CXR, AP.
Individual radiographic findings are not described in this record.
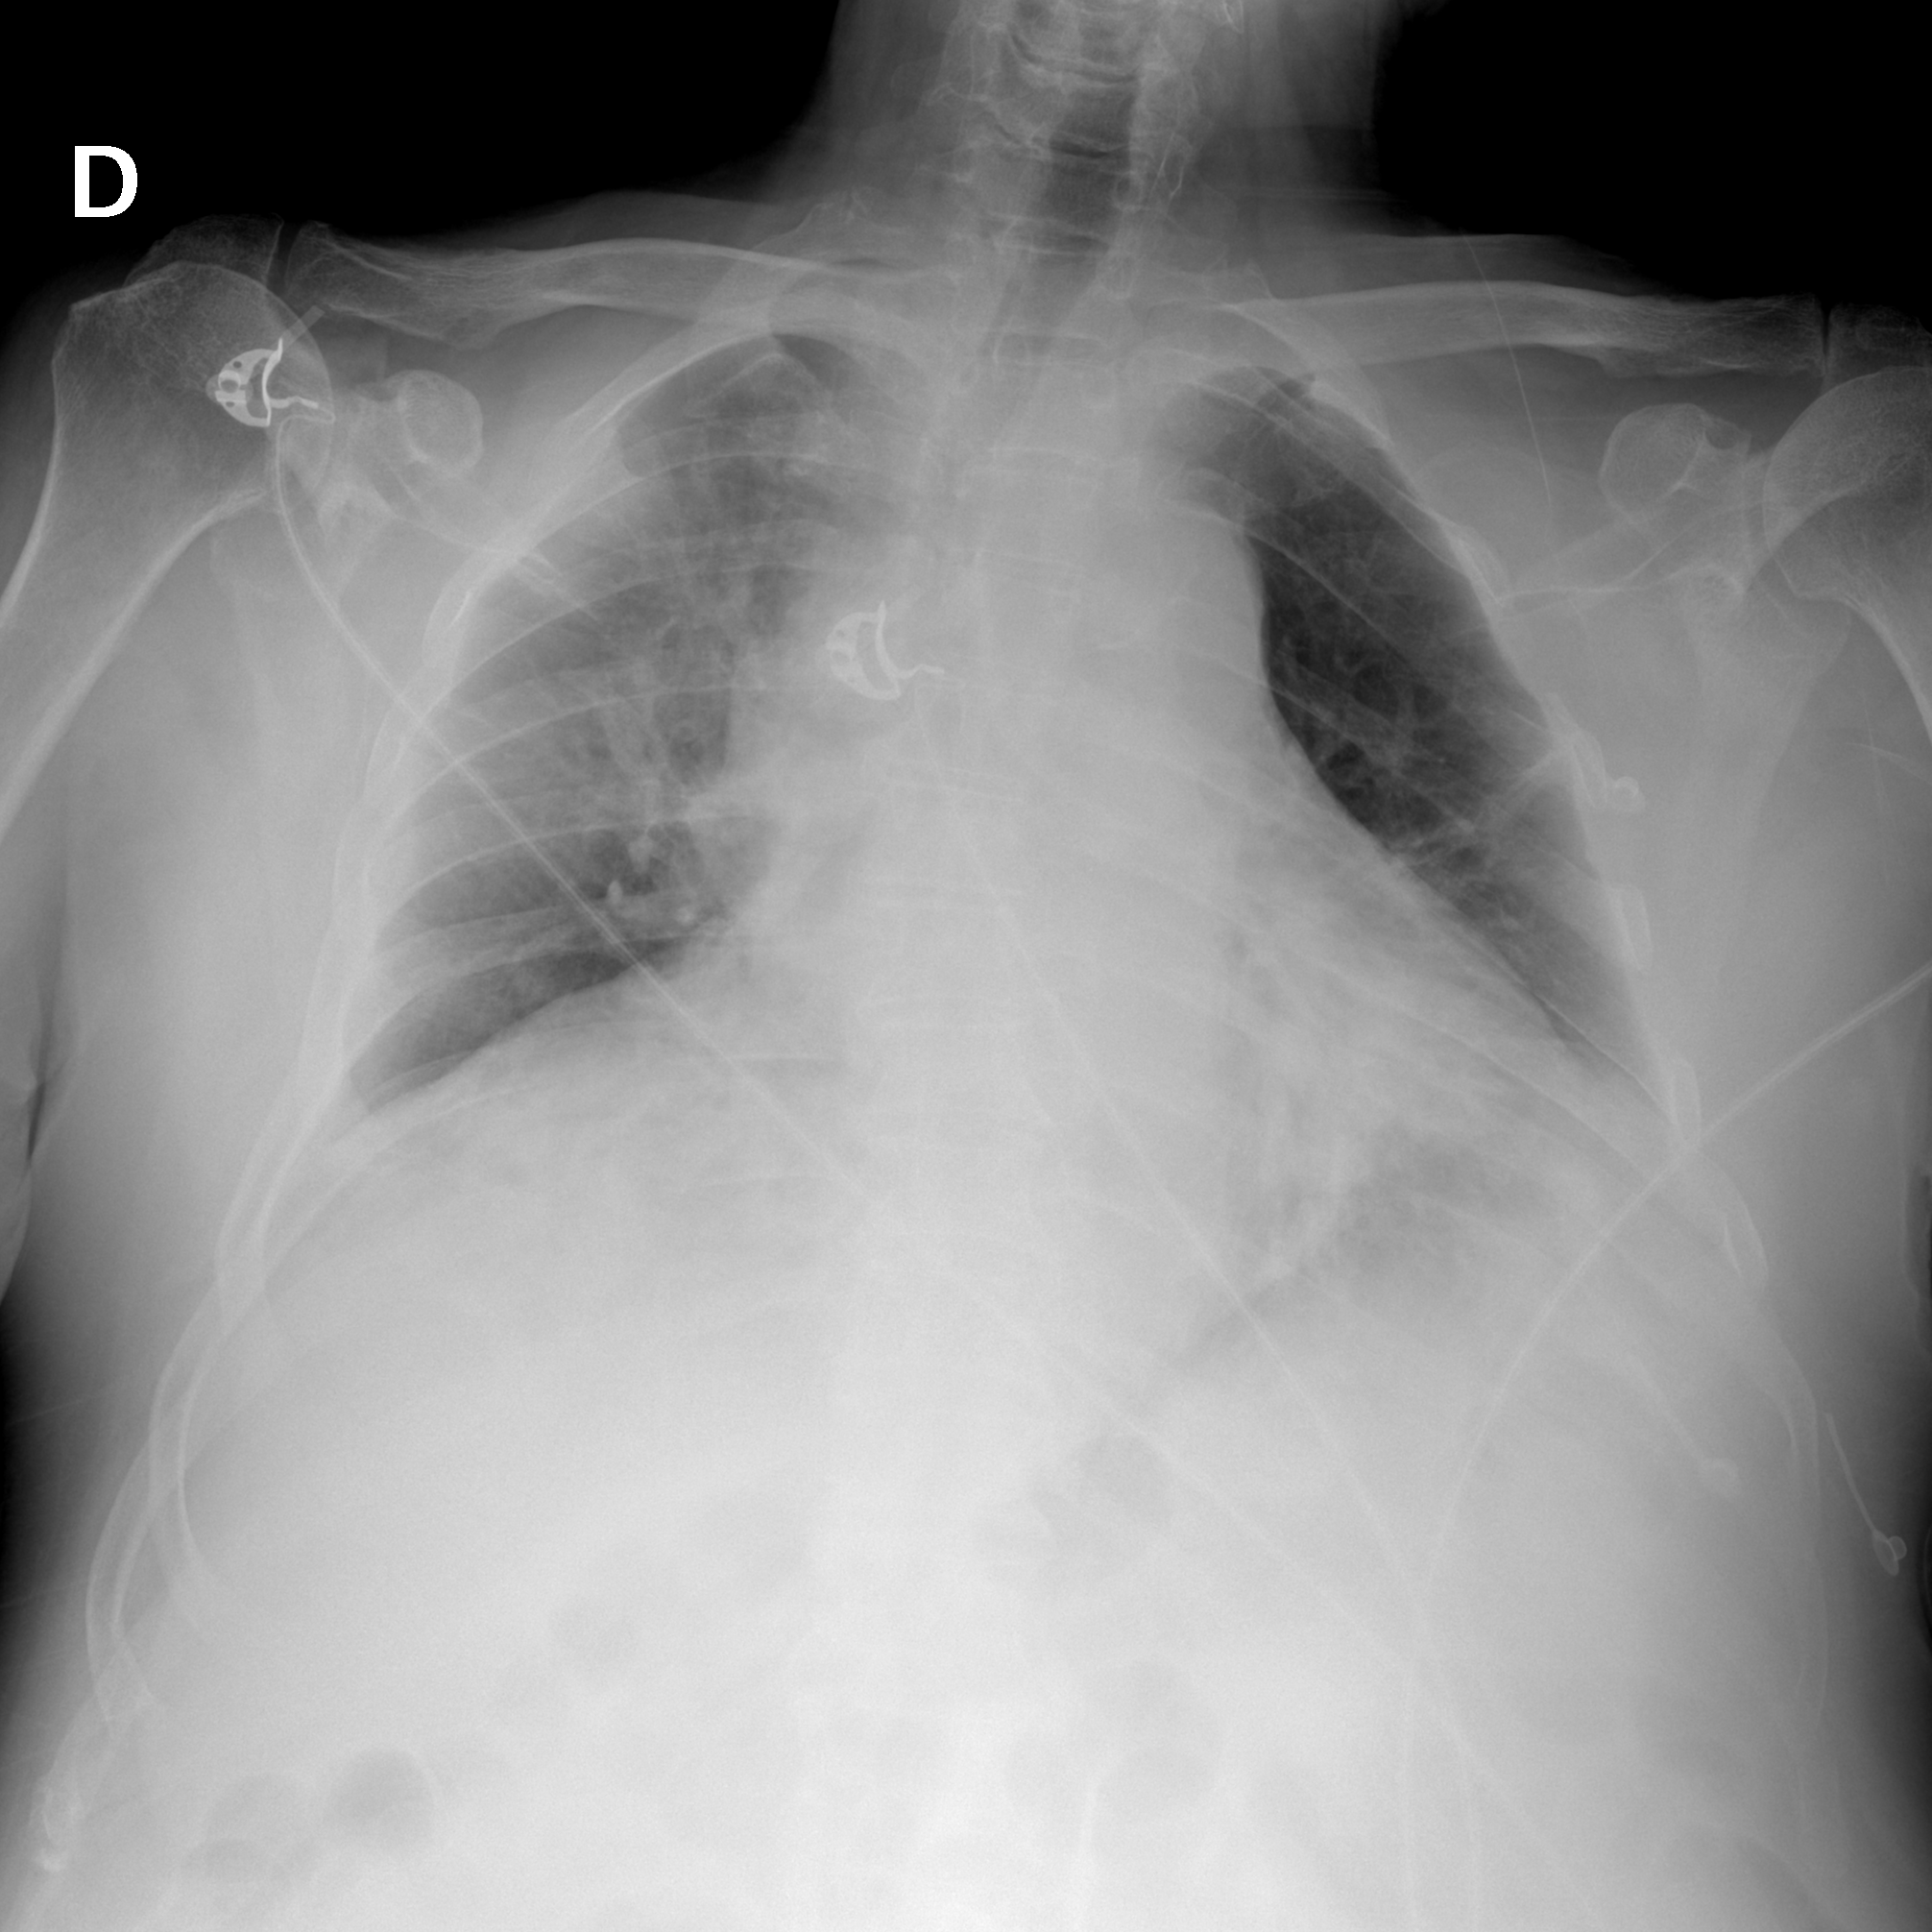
SARS-CoV-2 swab result: positive (virus detected)